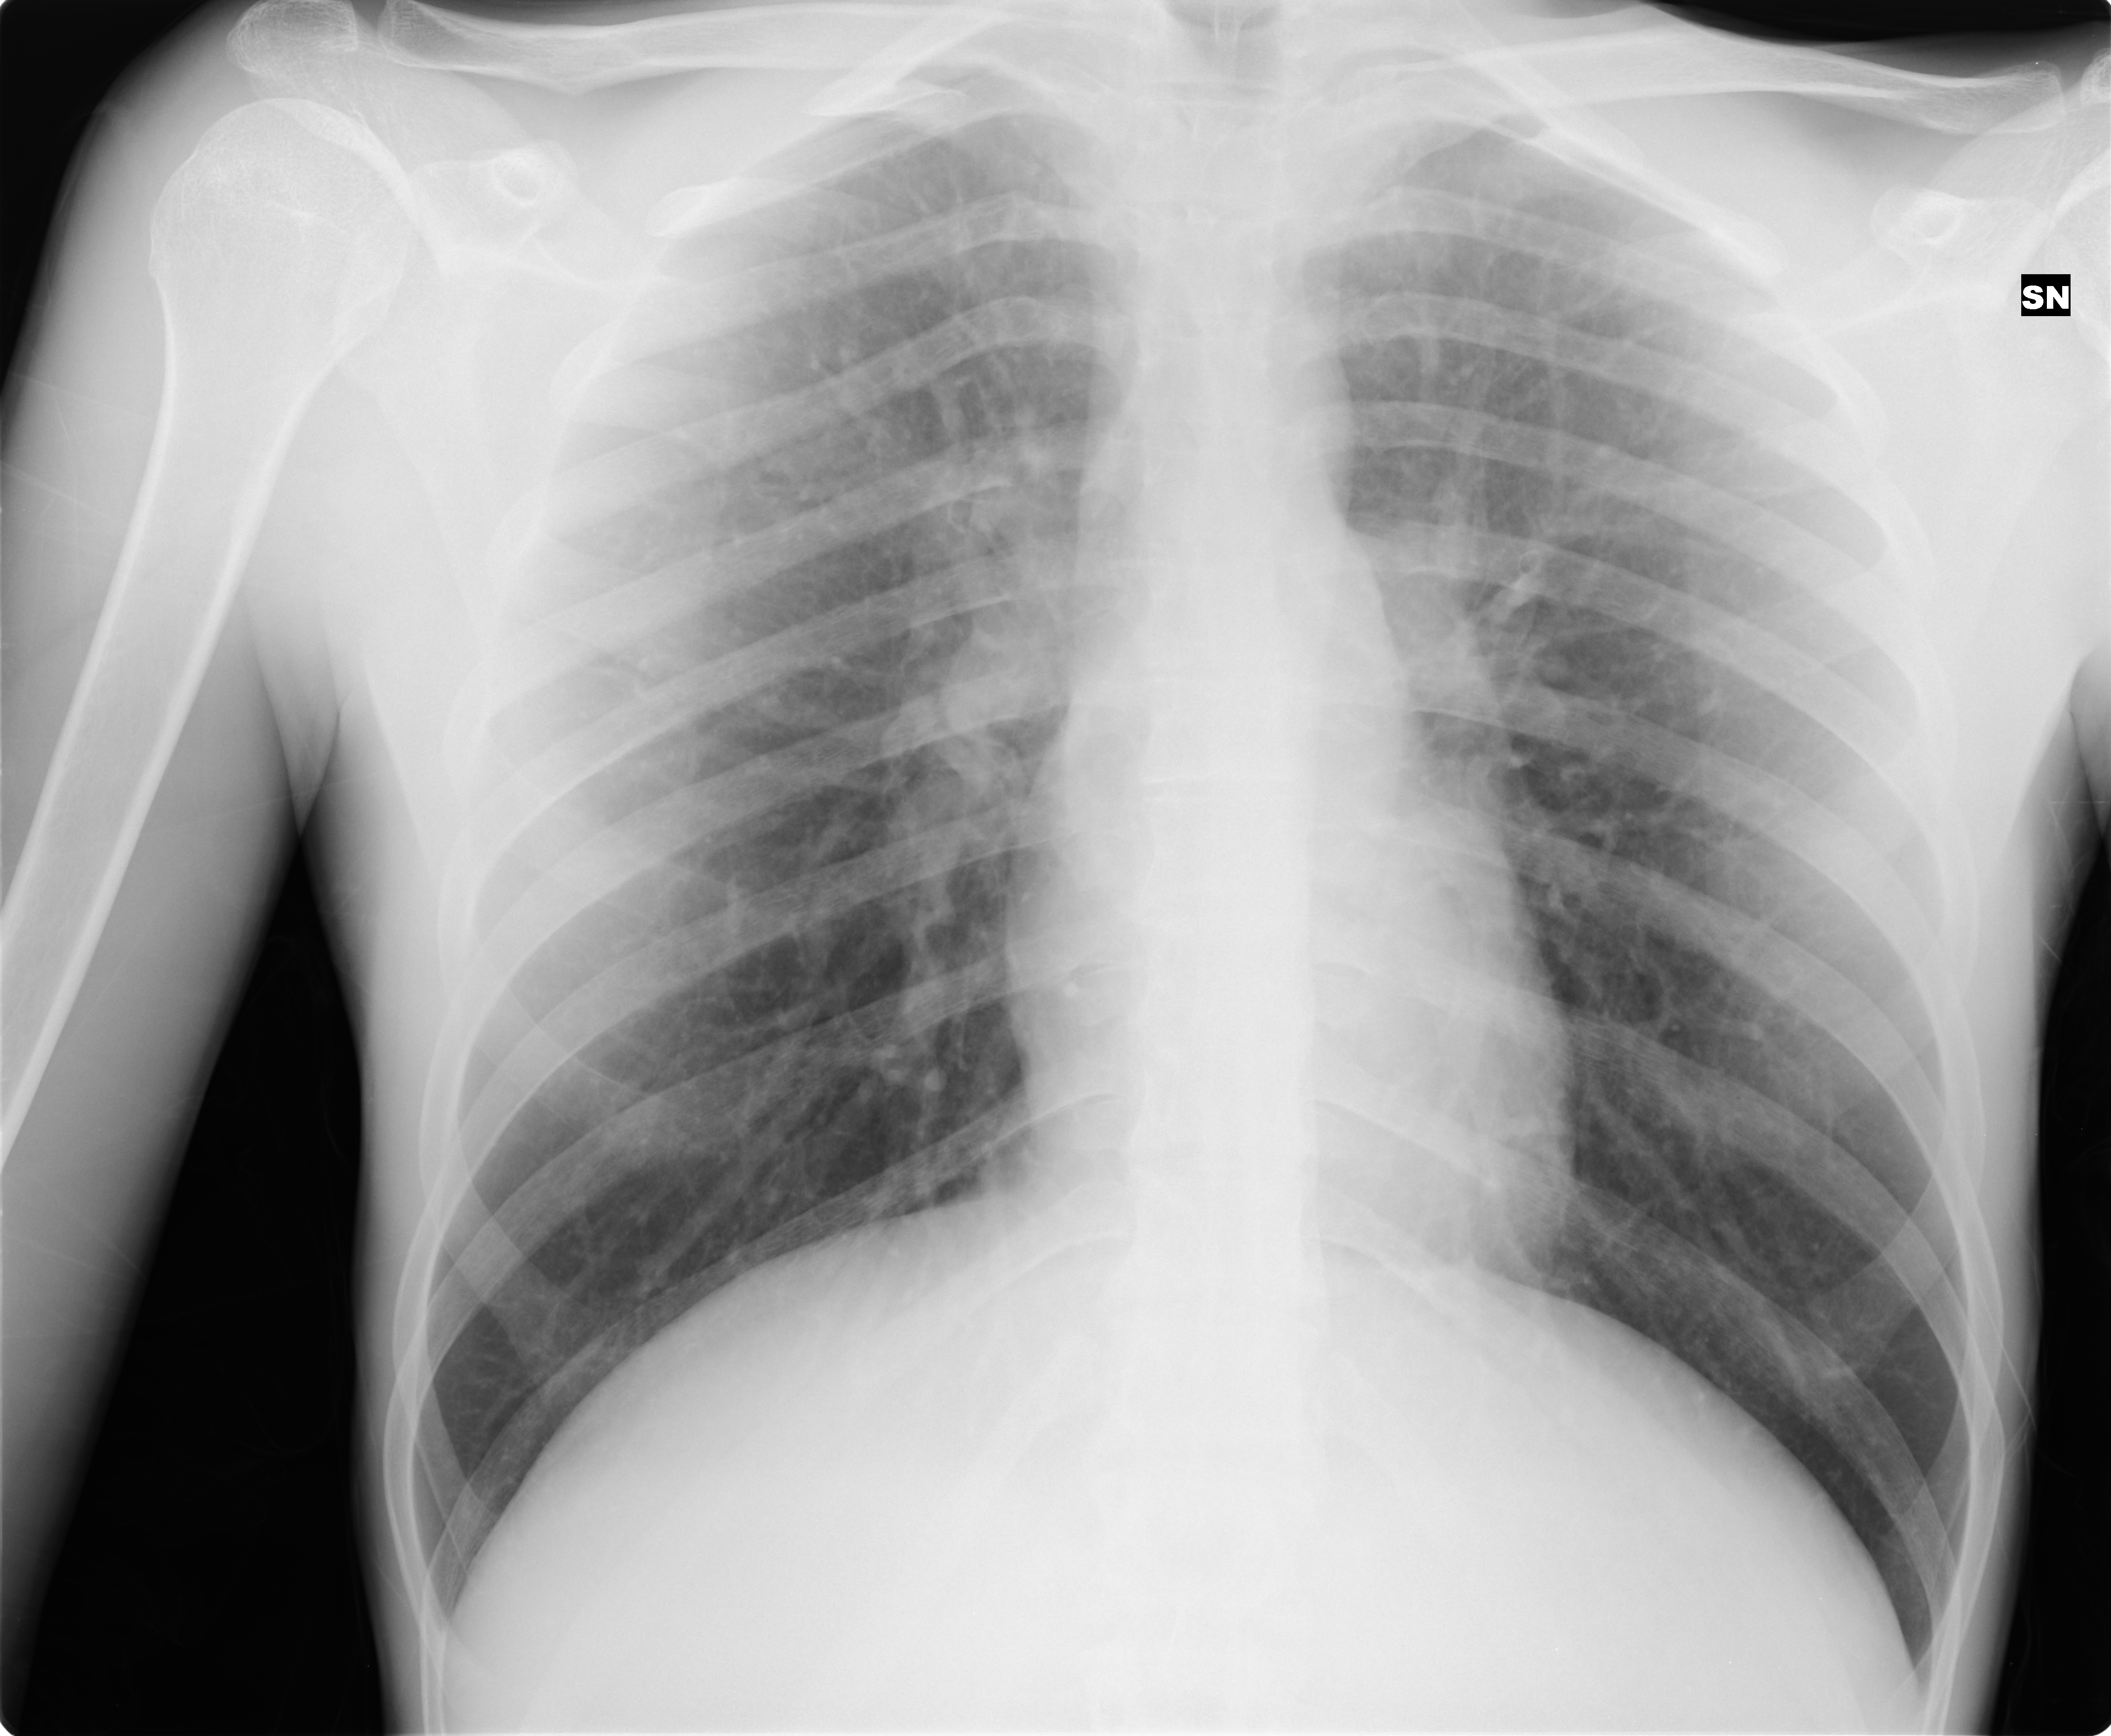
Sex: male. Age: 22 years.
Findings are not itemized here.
Chest X-ray (CXR).
The patient's COVID-19 swab test came back negative.
Review by radiologists found no apparent lung pathology.